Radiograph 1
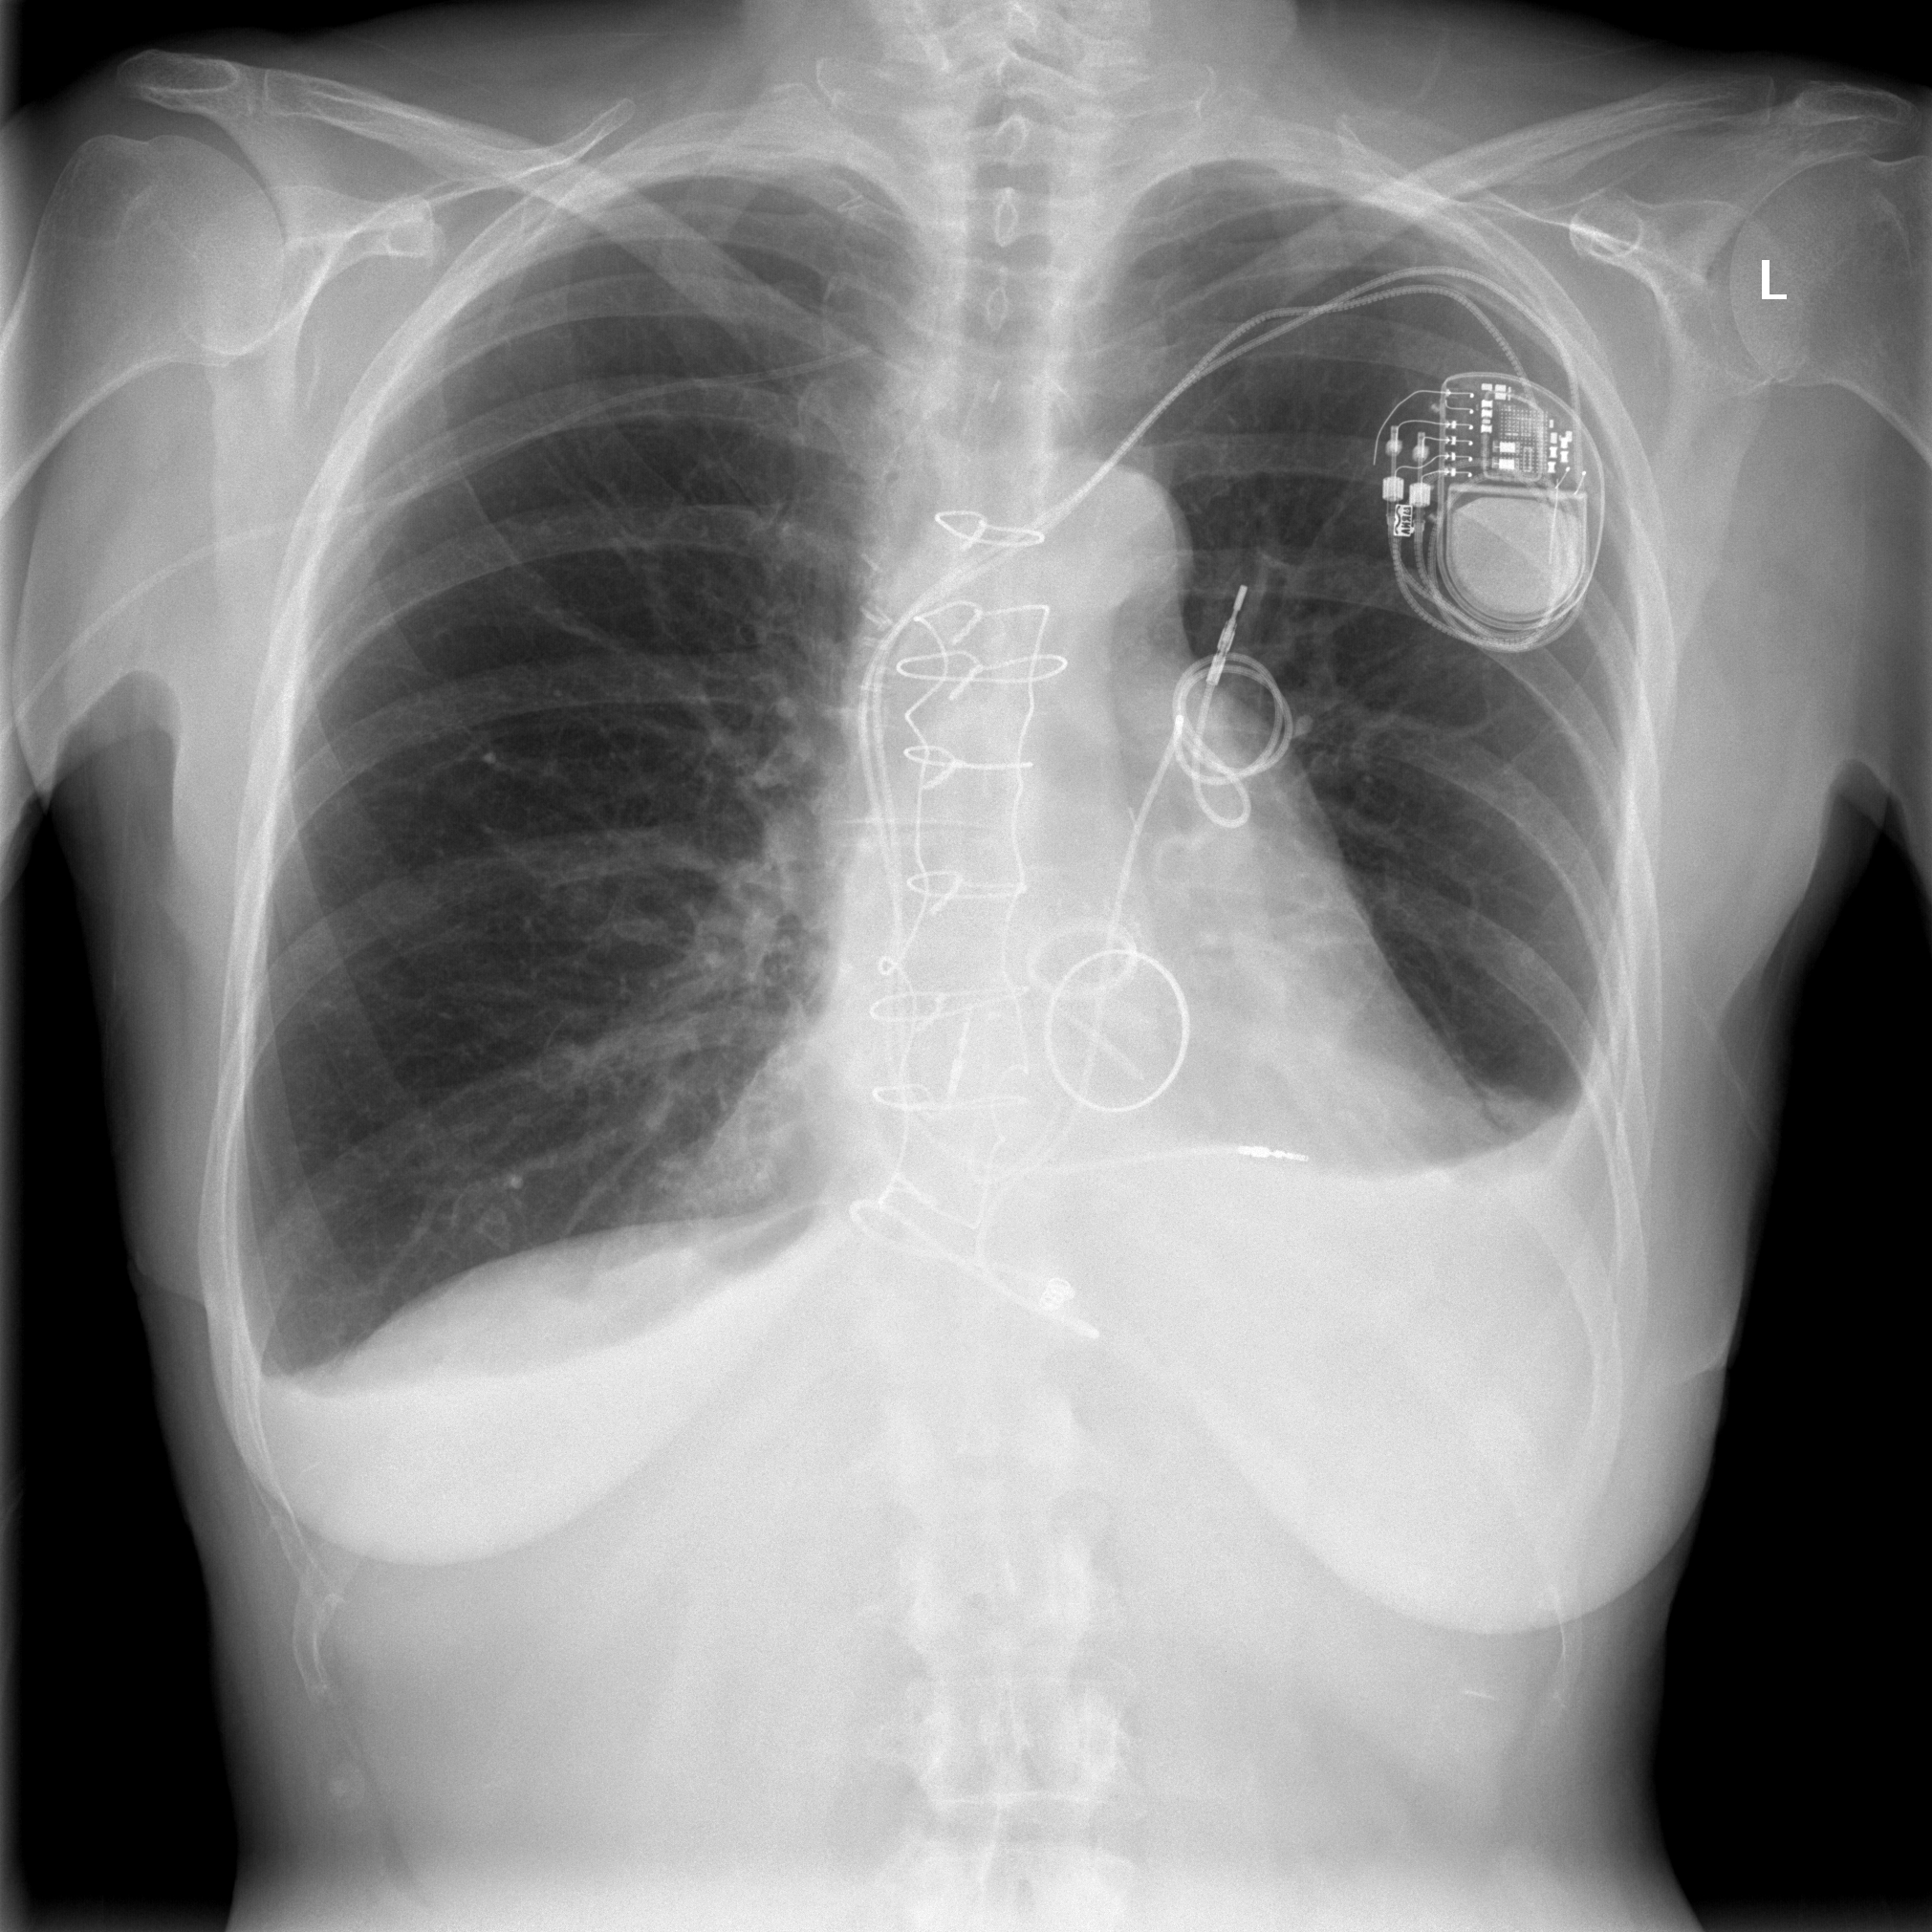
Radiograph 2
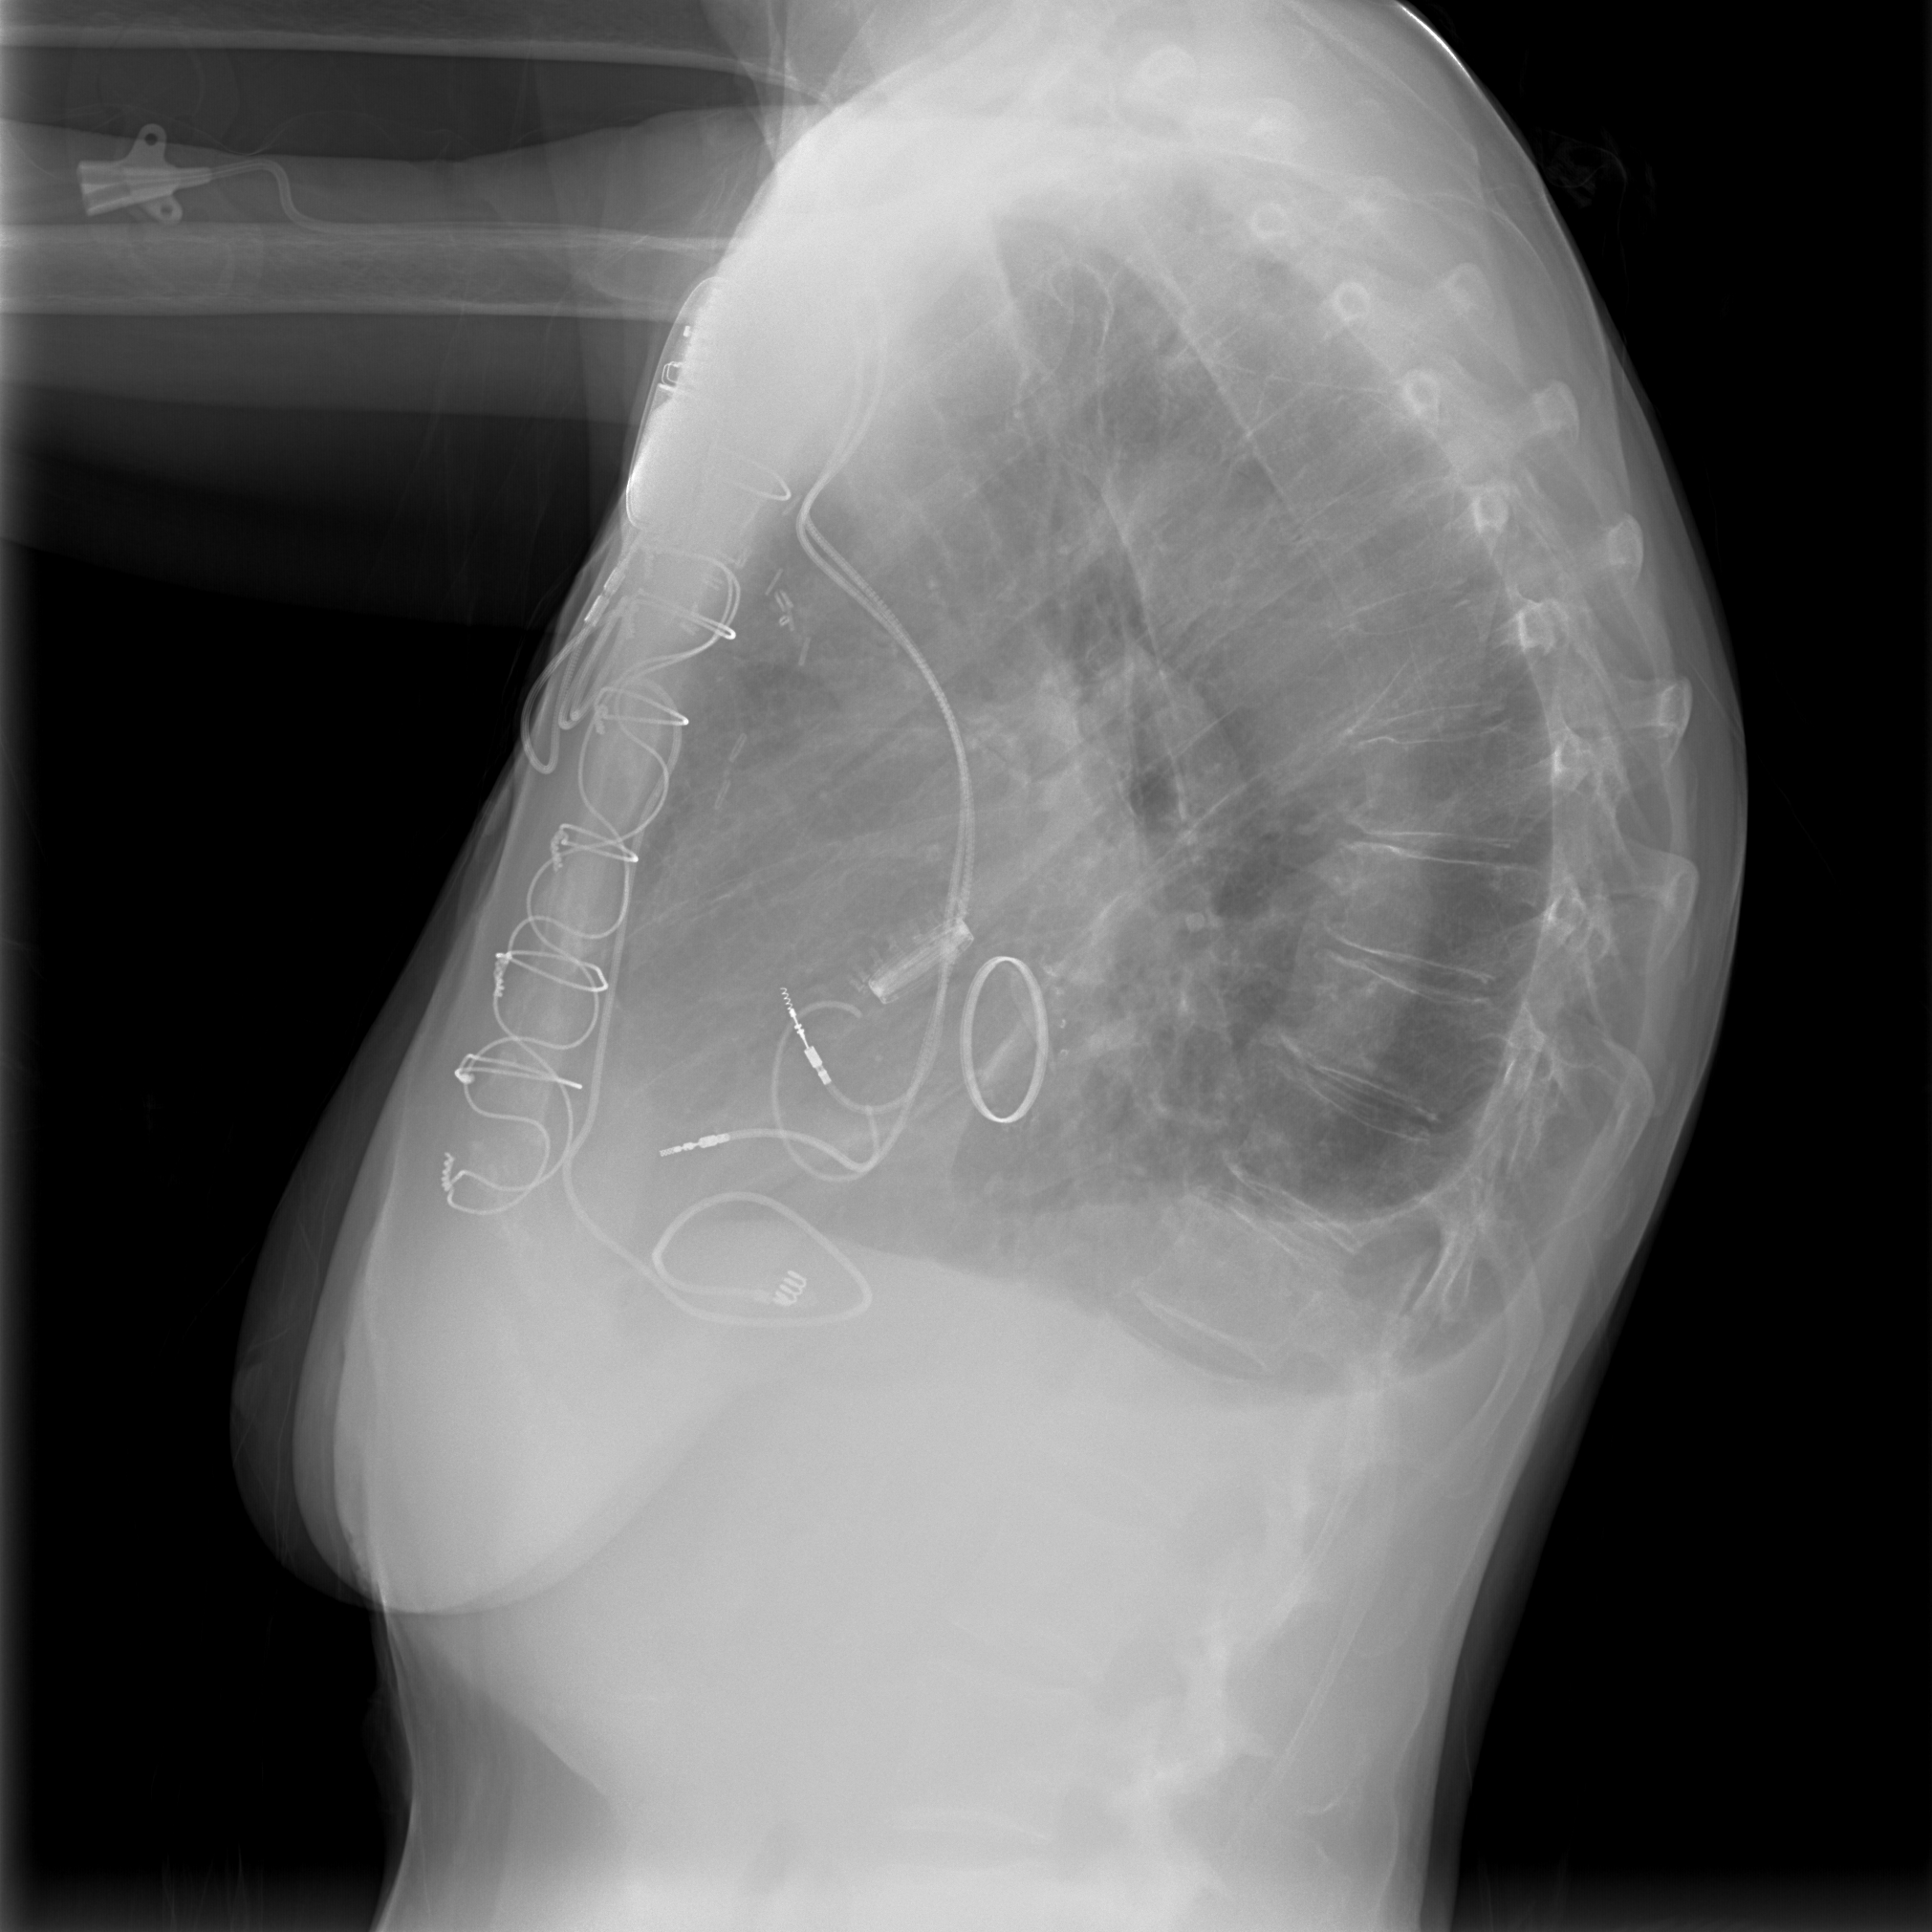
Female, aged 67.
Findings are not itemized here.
Chest radiographs from one examination: PA (Radiograph 1), lateral (Radiograph 2).
Laboratory testing of a nasopharyngeal swab was positive for SARS-CoV-2.
According to the record, there is no apparent lung pathology.